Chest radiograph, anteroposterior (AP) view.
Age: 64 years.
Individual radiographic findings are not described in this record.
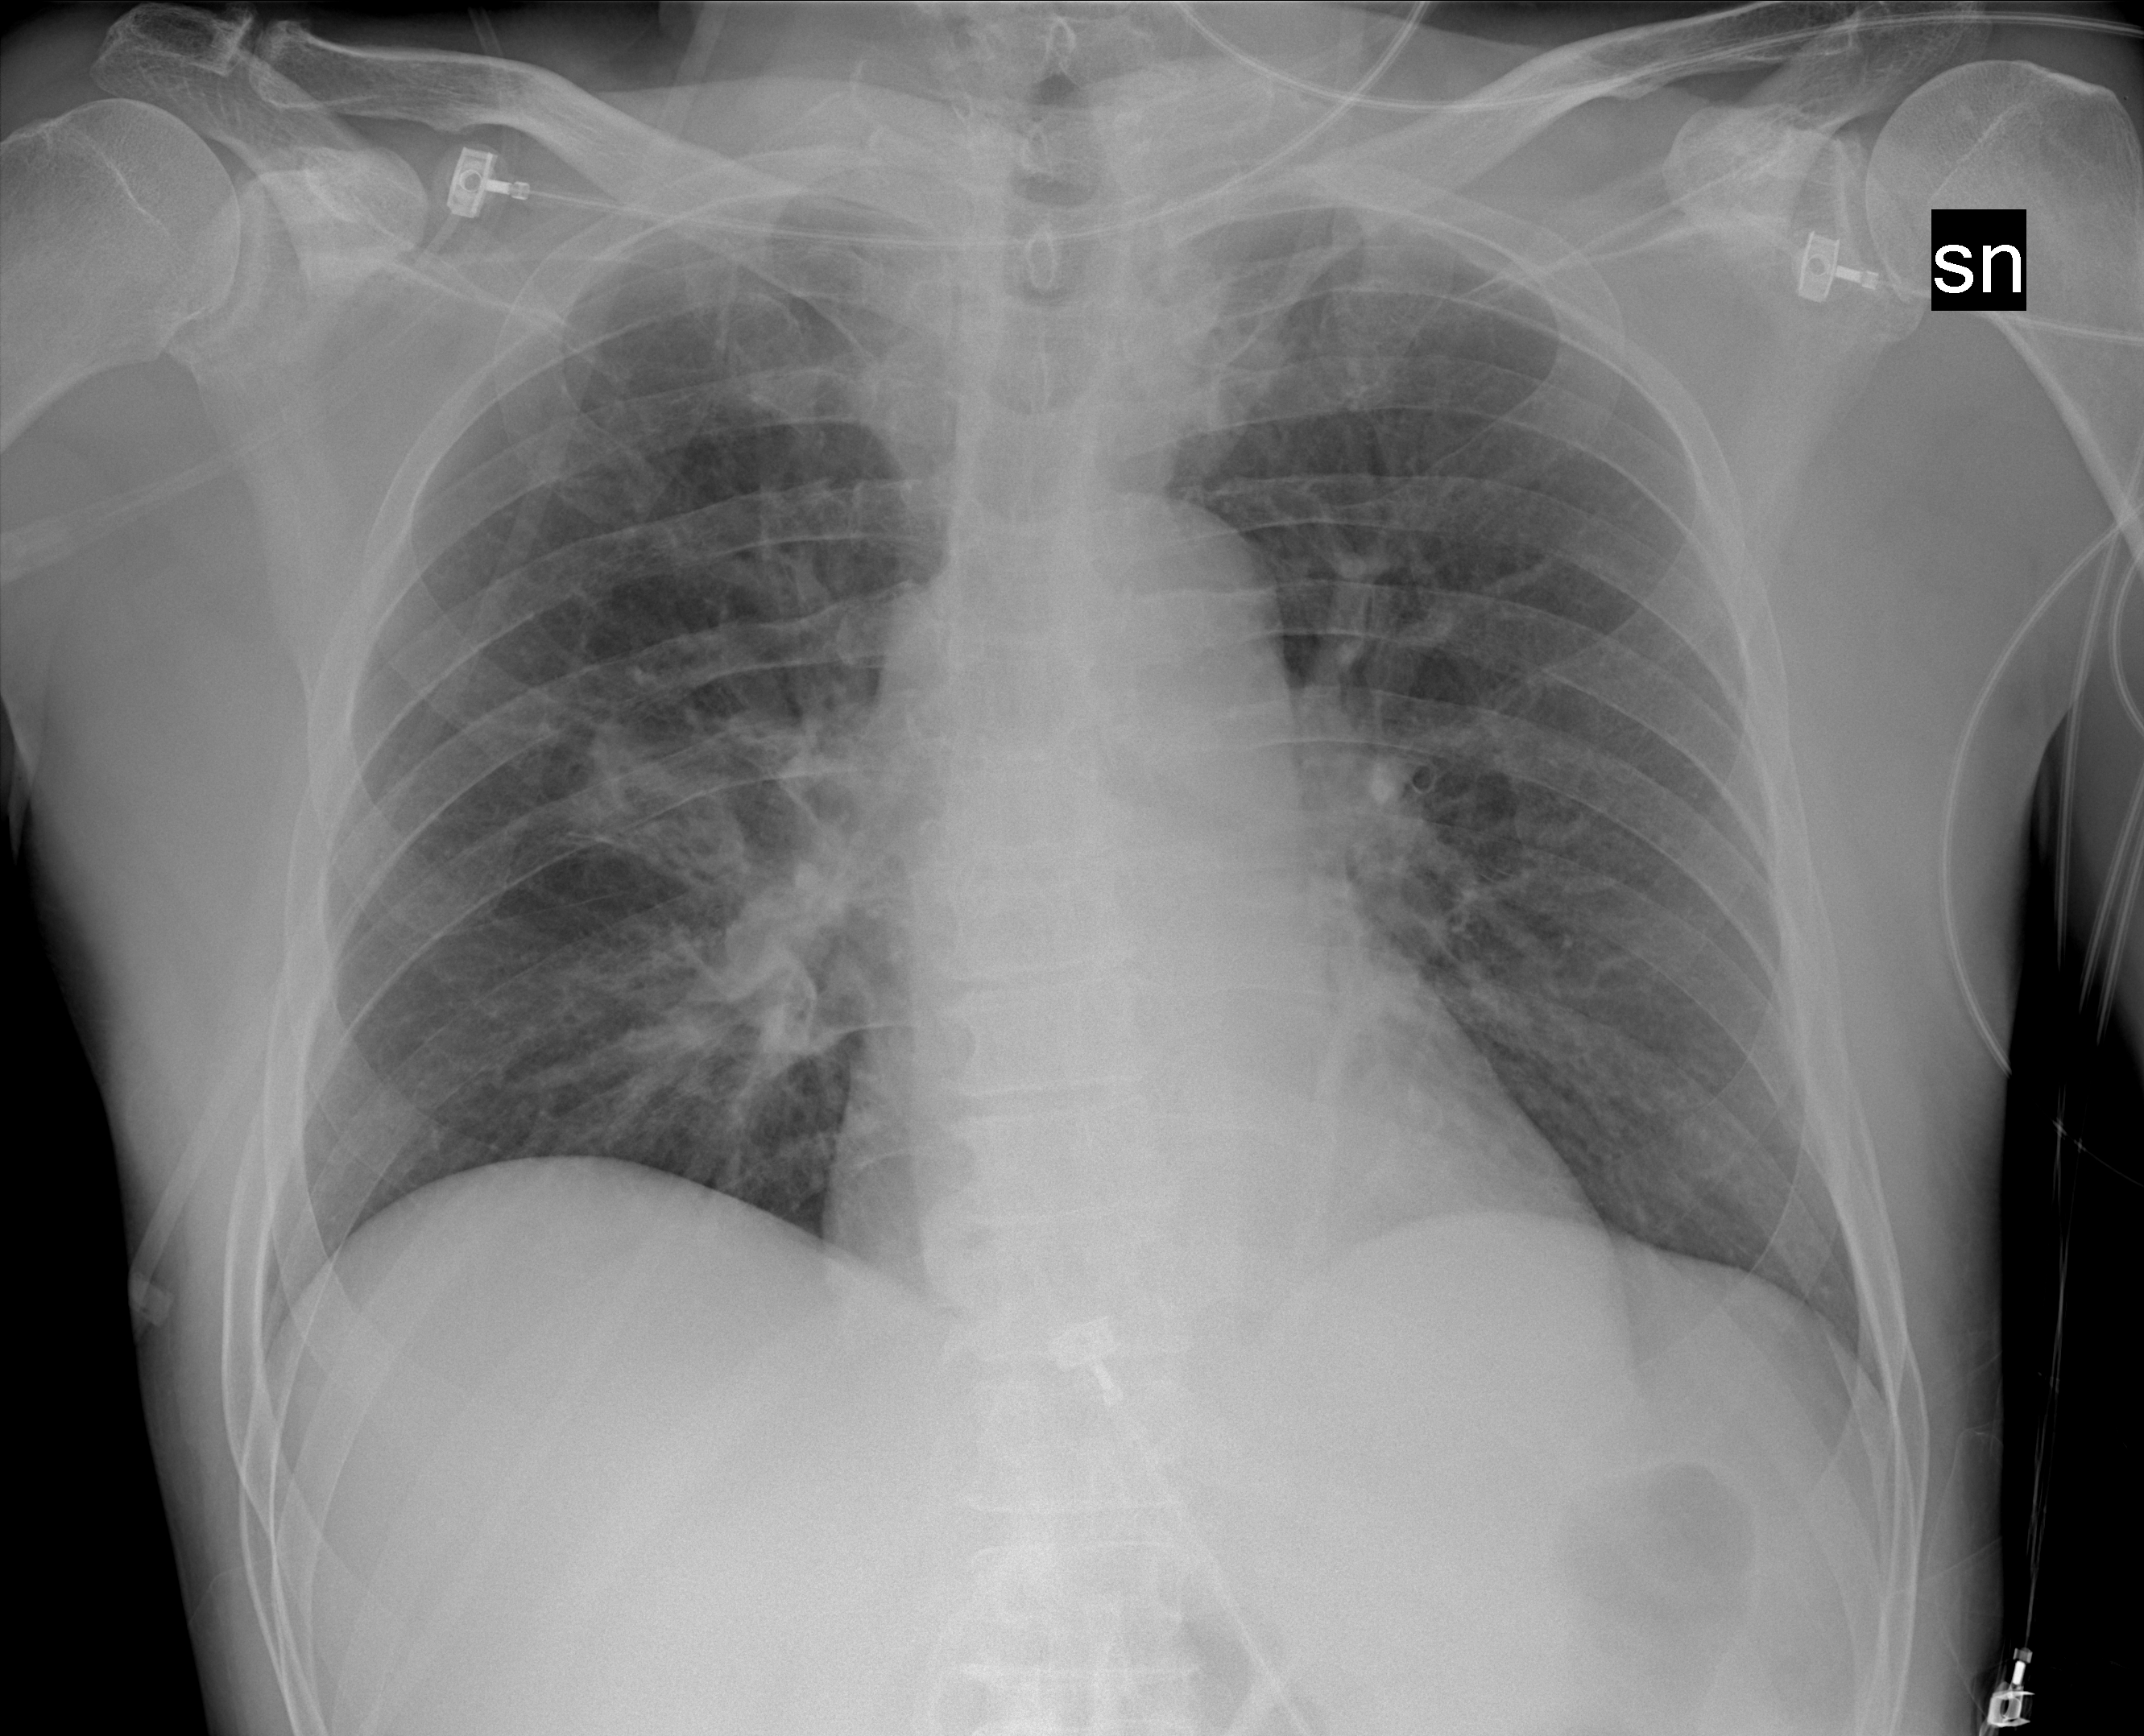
{"sex": "male", "covid19_swab": "negative (virus not detected)", "radiologist_review": "abnormal (finding recorded)"}